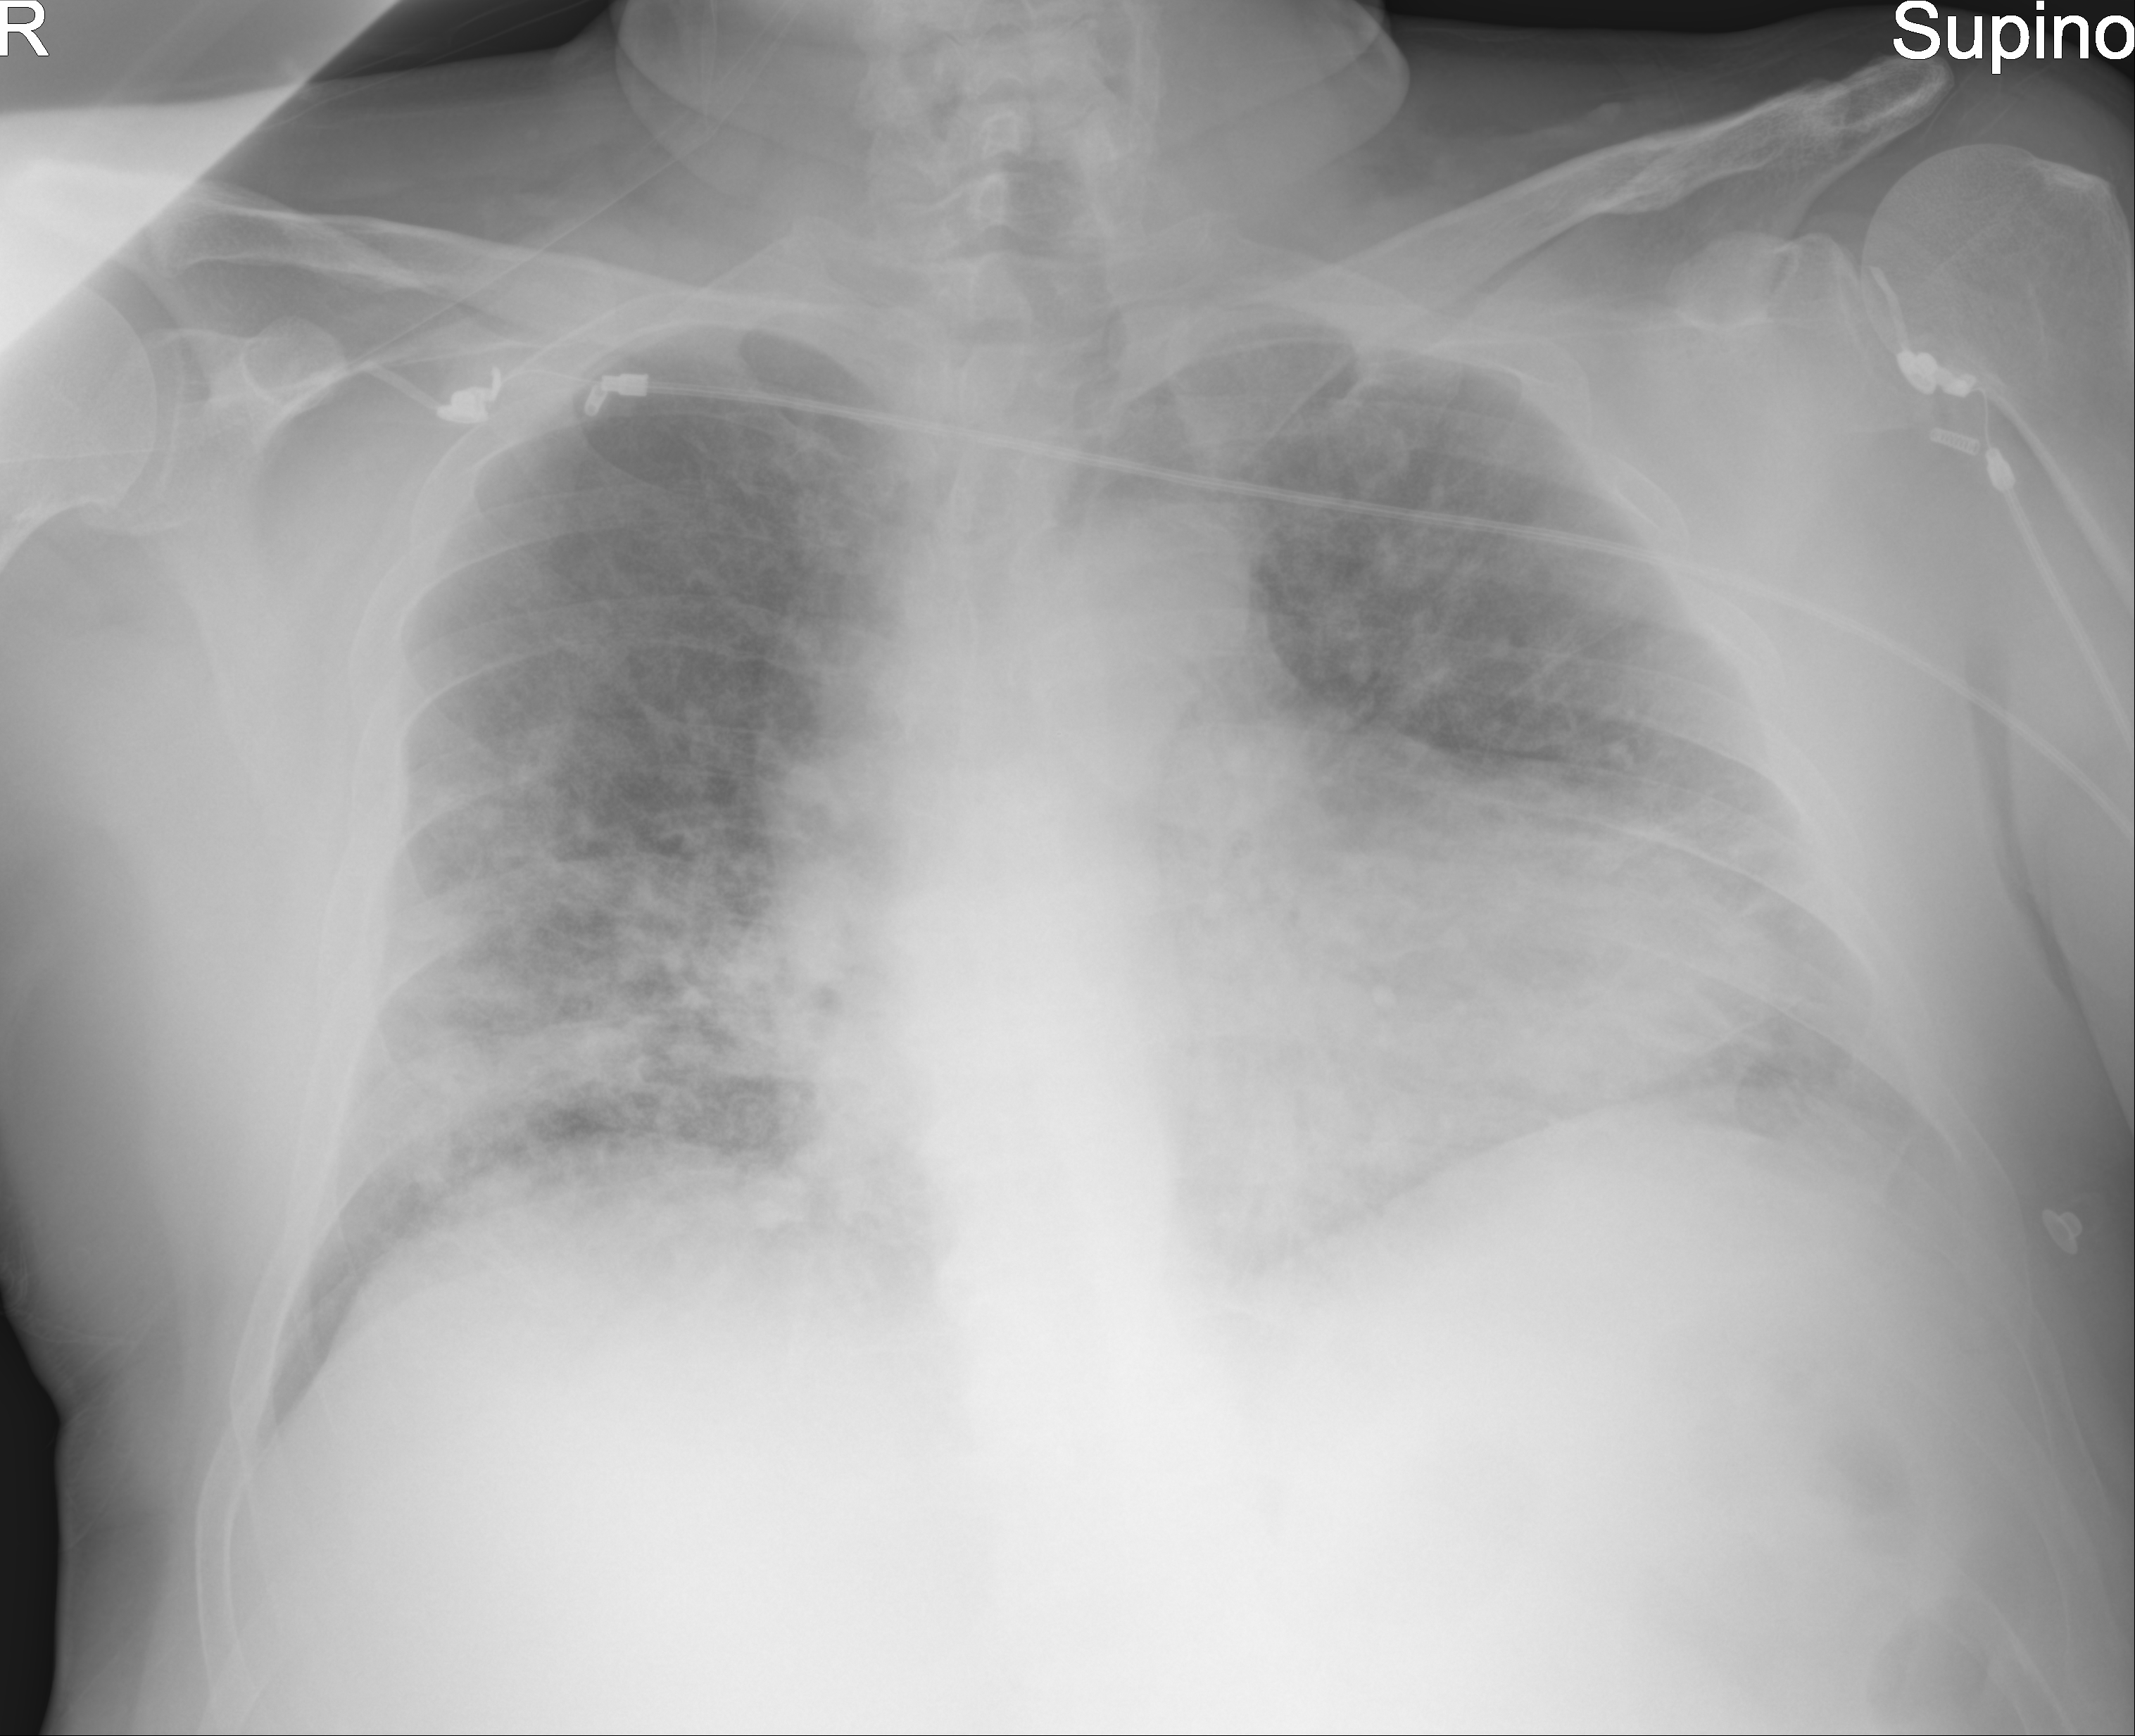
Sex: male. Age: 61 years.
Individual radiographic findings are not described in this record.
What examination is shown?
CXR, anteroposterior (AP).
The nasopharyngeal swab was positive for SARS-CoV-2.